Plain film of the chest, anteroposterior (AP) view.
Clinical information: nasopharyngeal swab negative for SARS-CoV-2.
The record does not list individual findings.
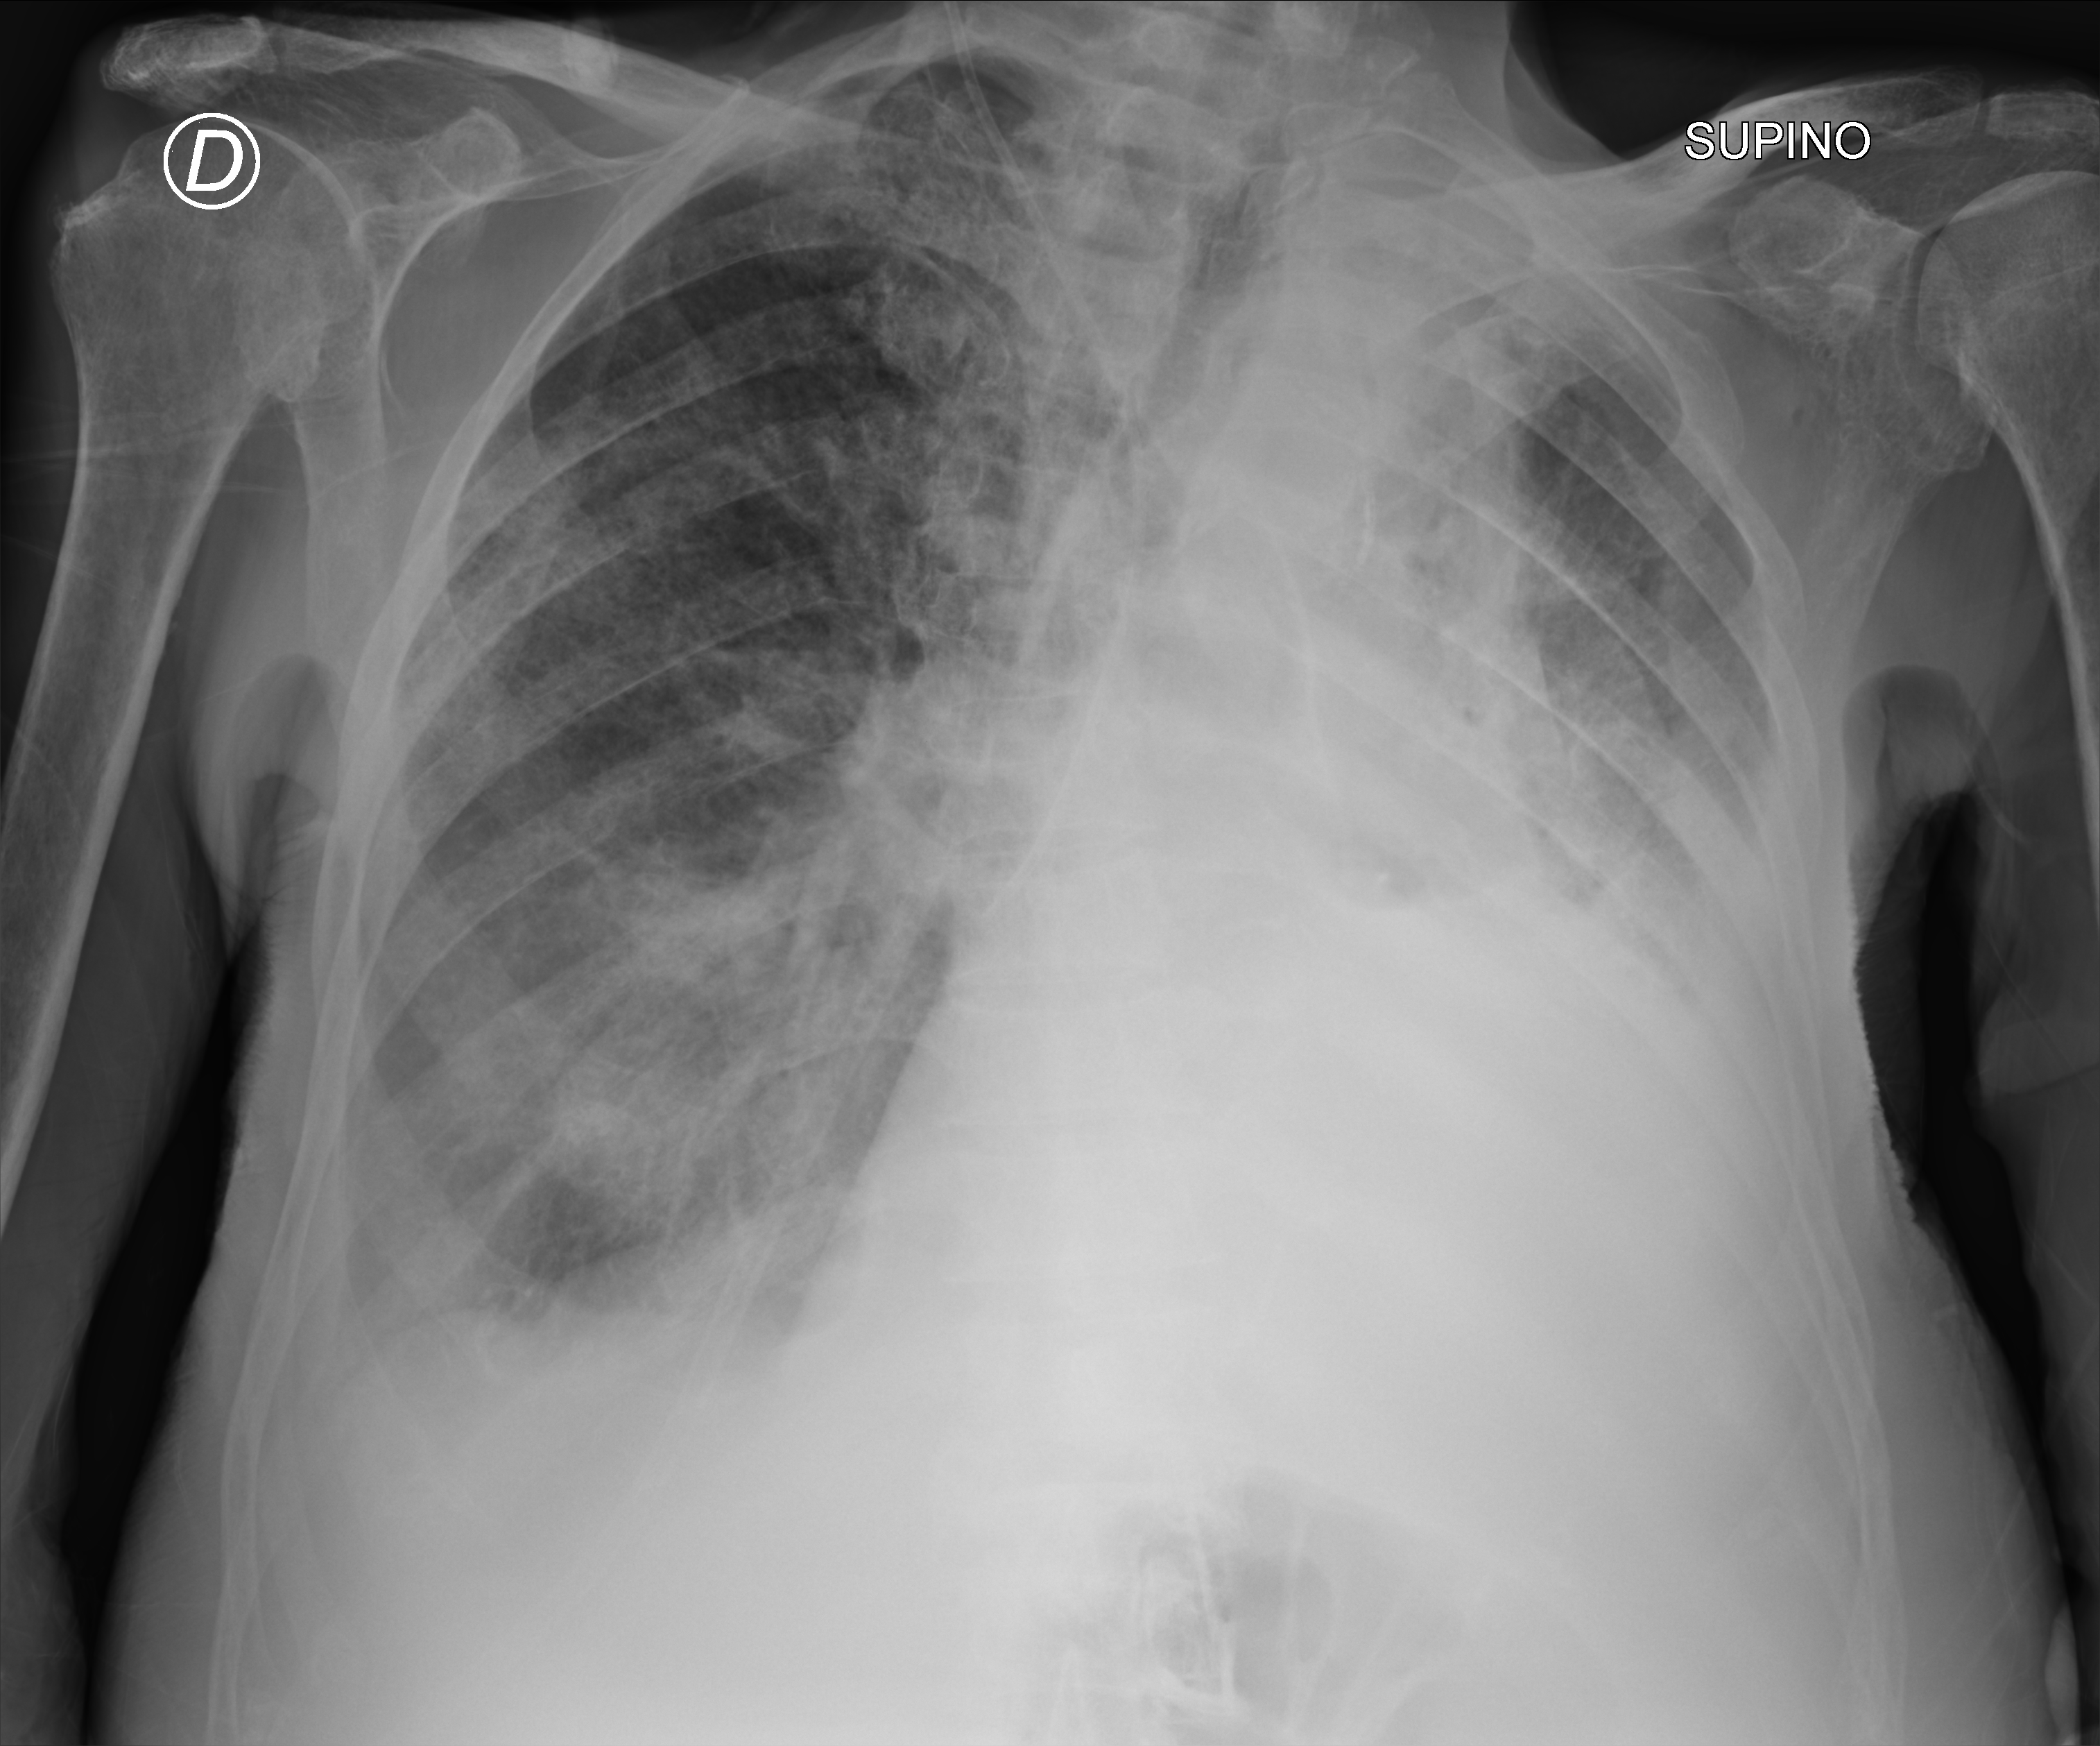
The examination was labelled abnormal.